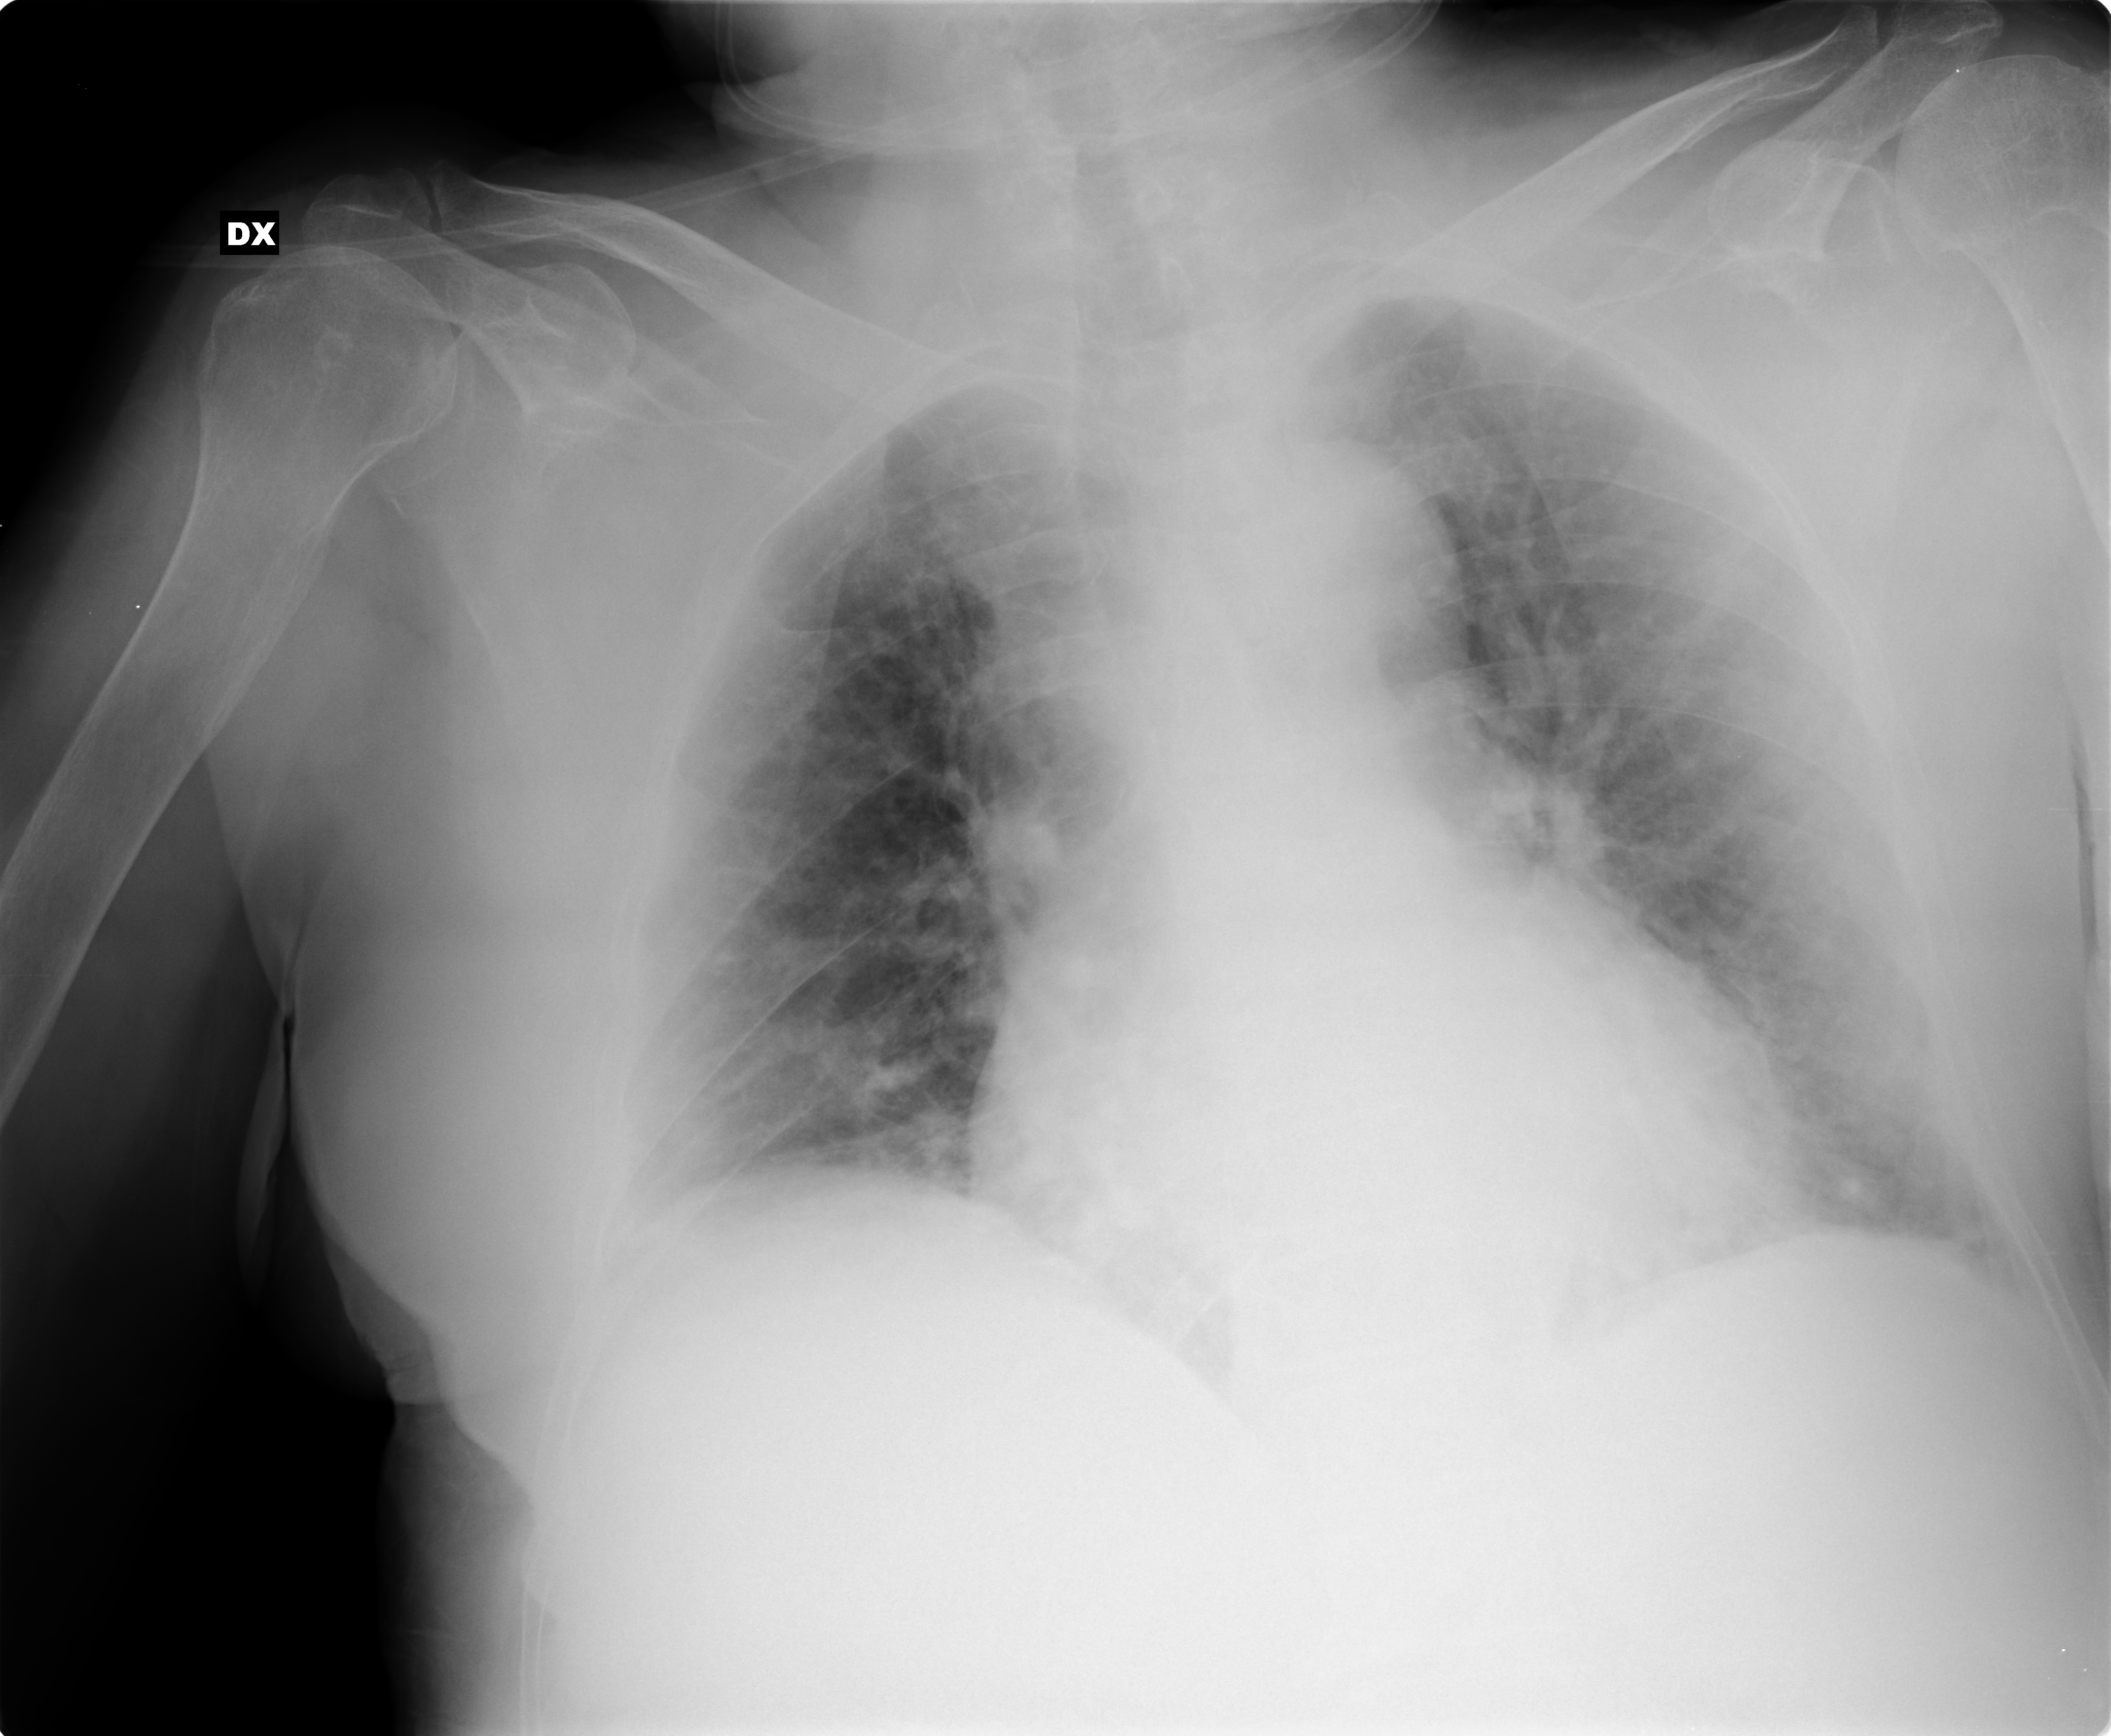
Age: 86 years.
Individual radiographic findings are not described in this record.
{
  "study": "CXR",
  "patient_sex": "female",
  "sars_cov_2_swab": "positive"
}